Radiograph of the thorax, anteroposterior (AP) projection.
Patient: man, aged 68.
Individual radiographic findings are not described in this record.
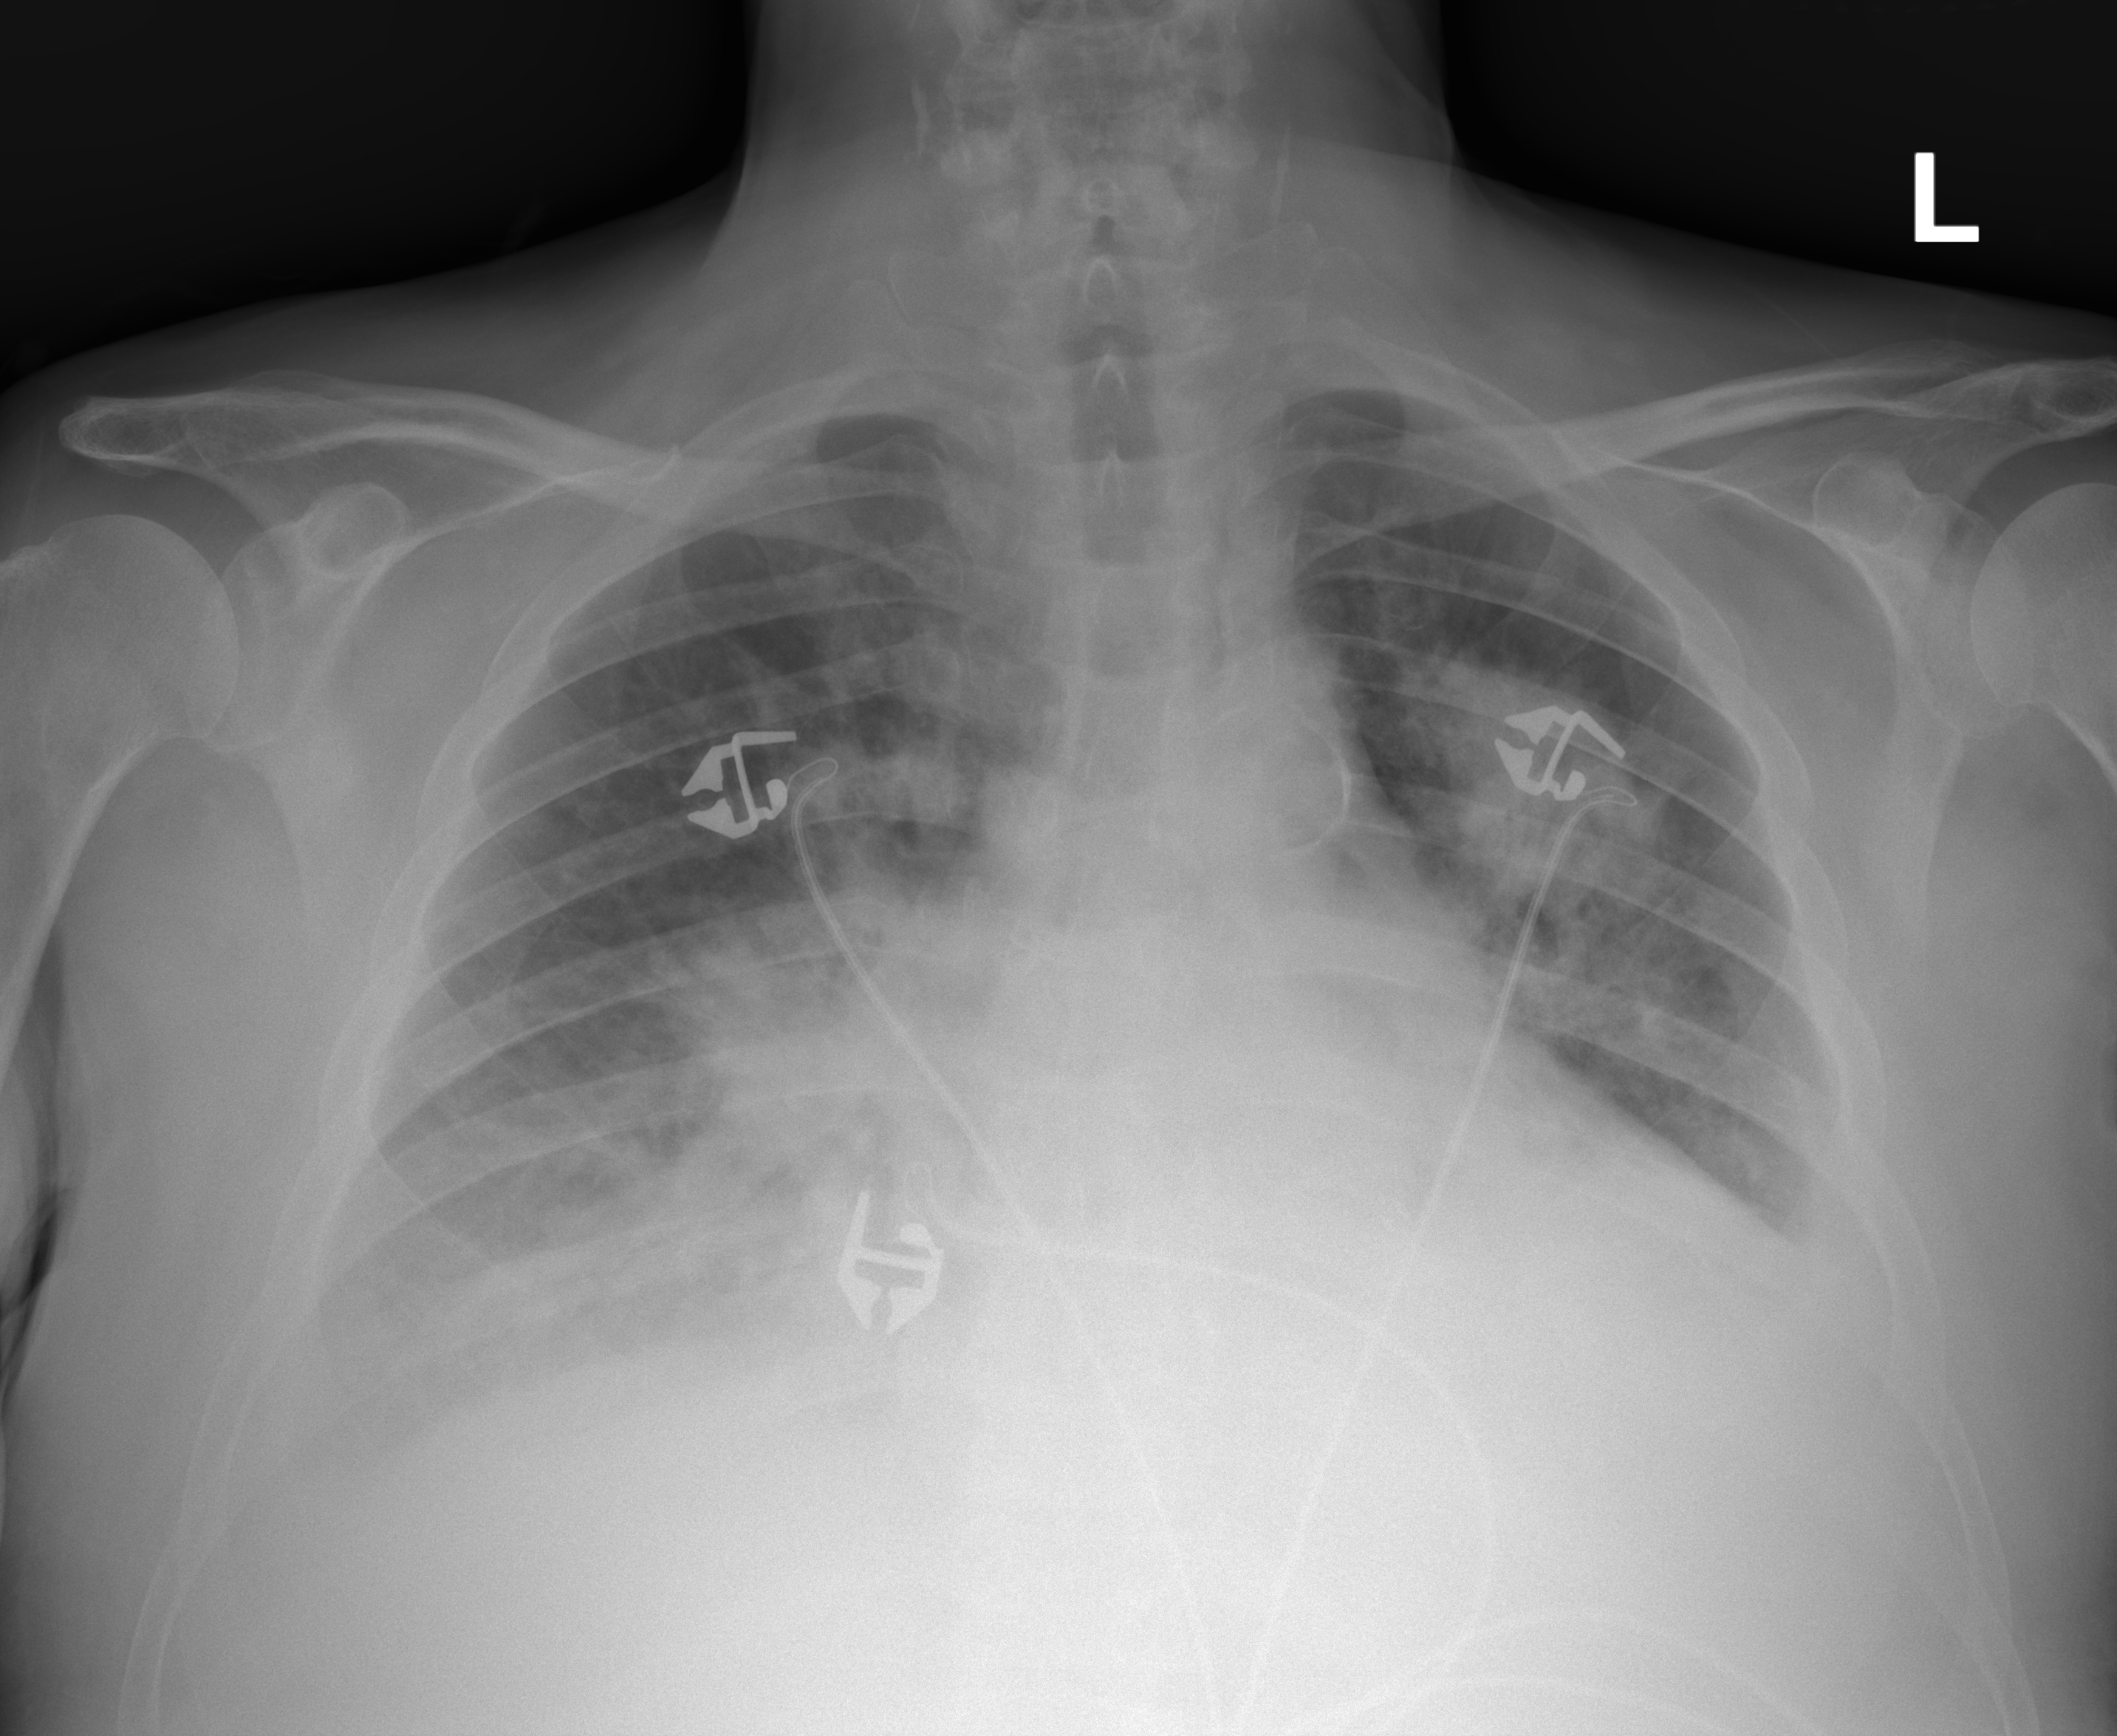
LABORATORY (SARS-CoV-2, nasopharyngeal swab):
Positive.
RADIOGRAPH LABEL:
Radiological finding recorded.